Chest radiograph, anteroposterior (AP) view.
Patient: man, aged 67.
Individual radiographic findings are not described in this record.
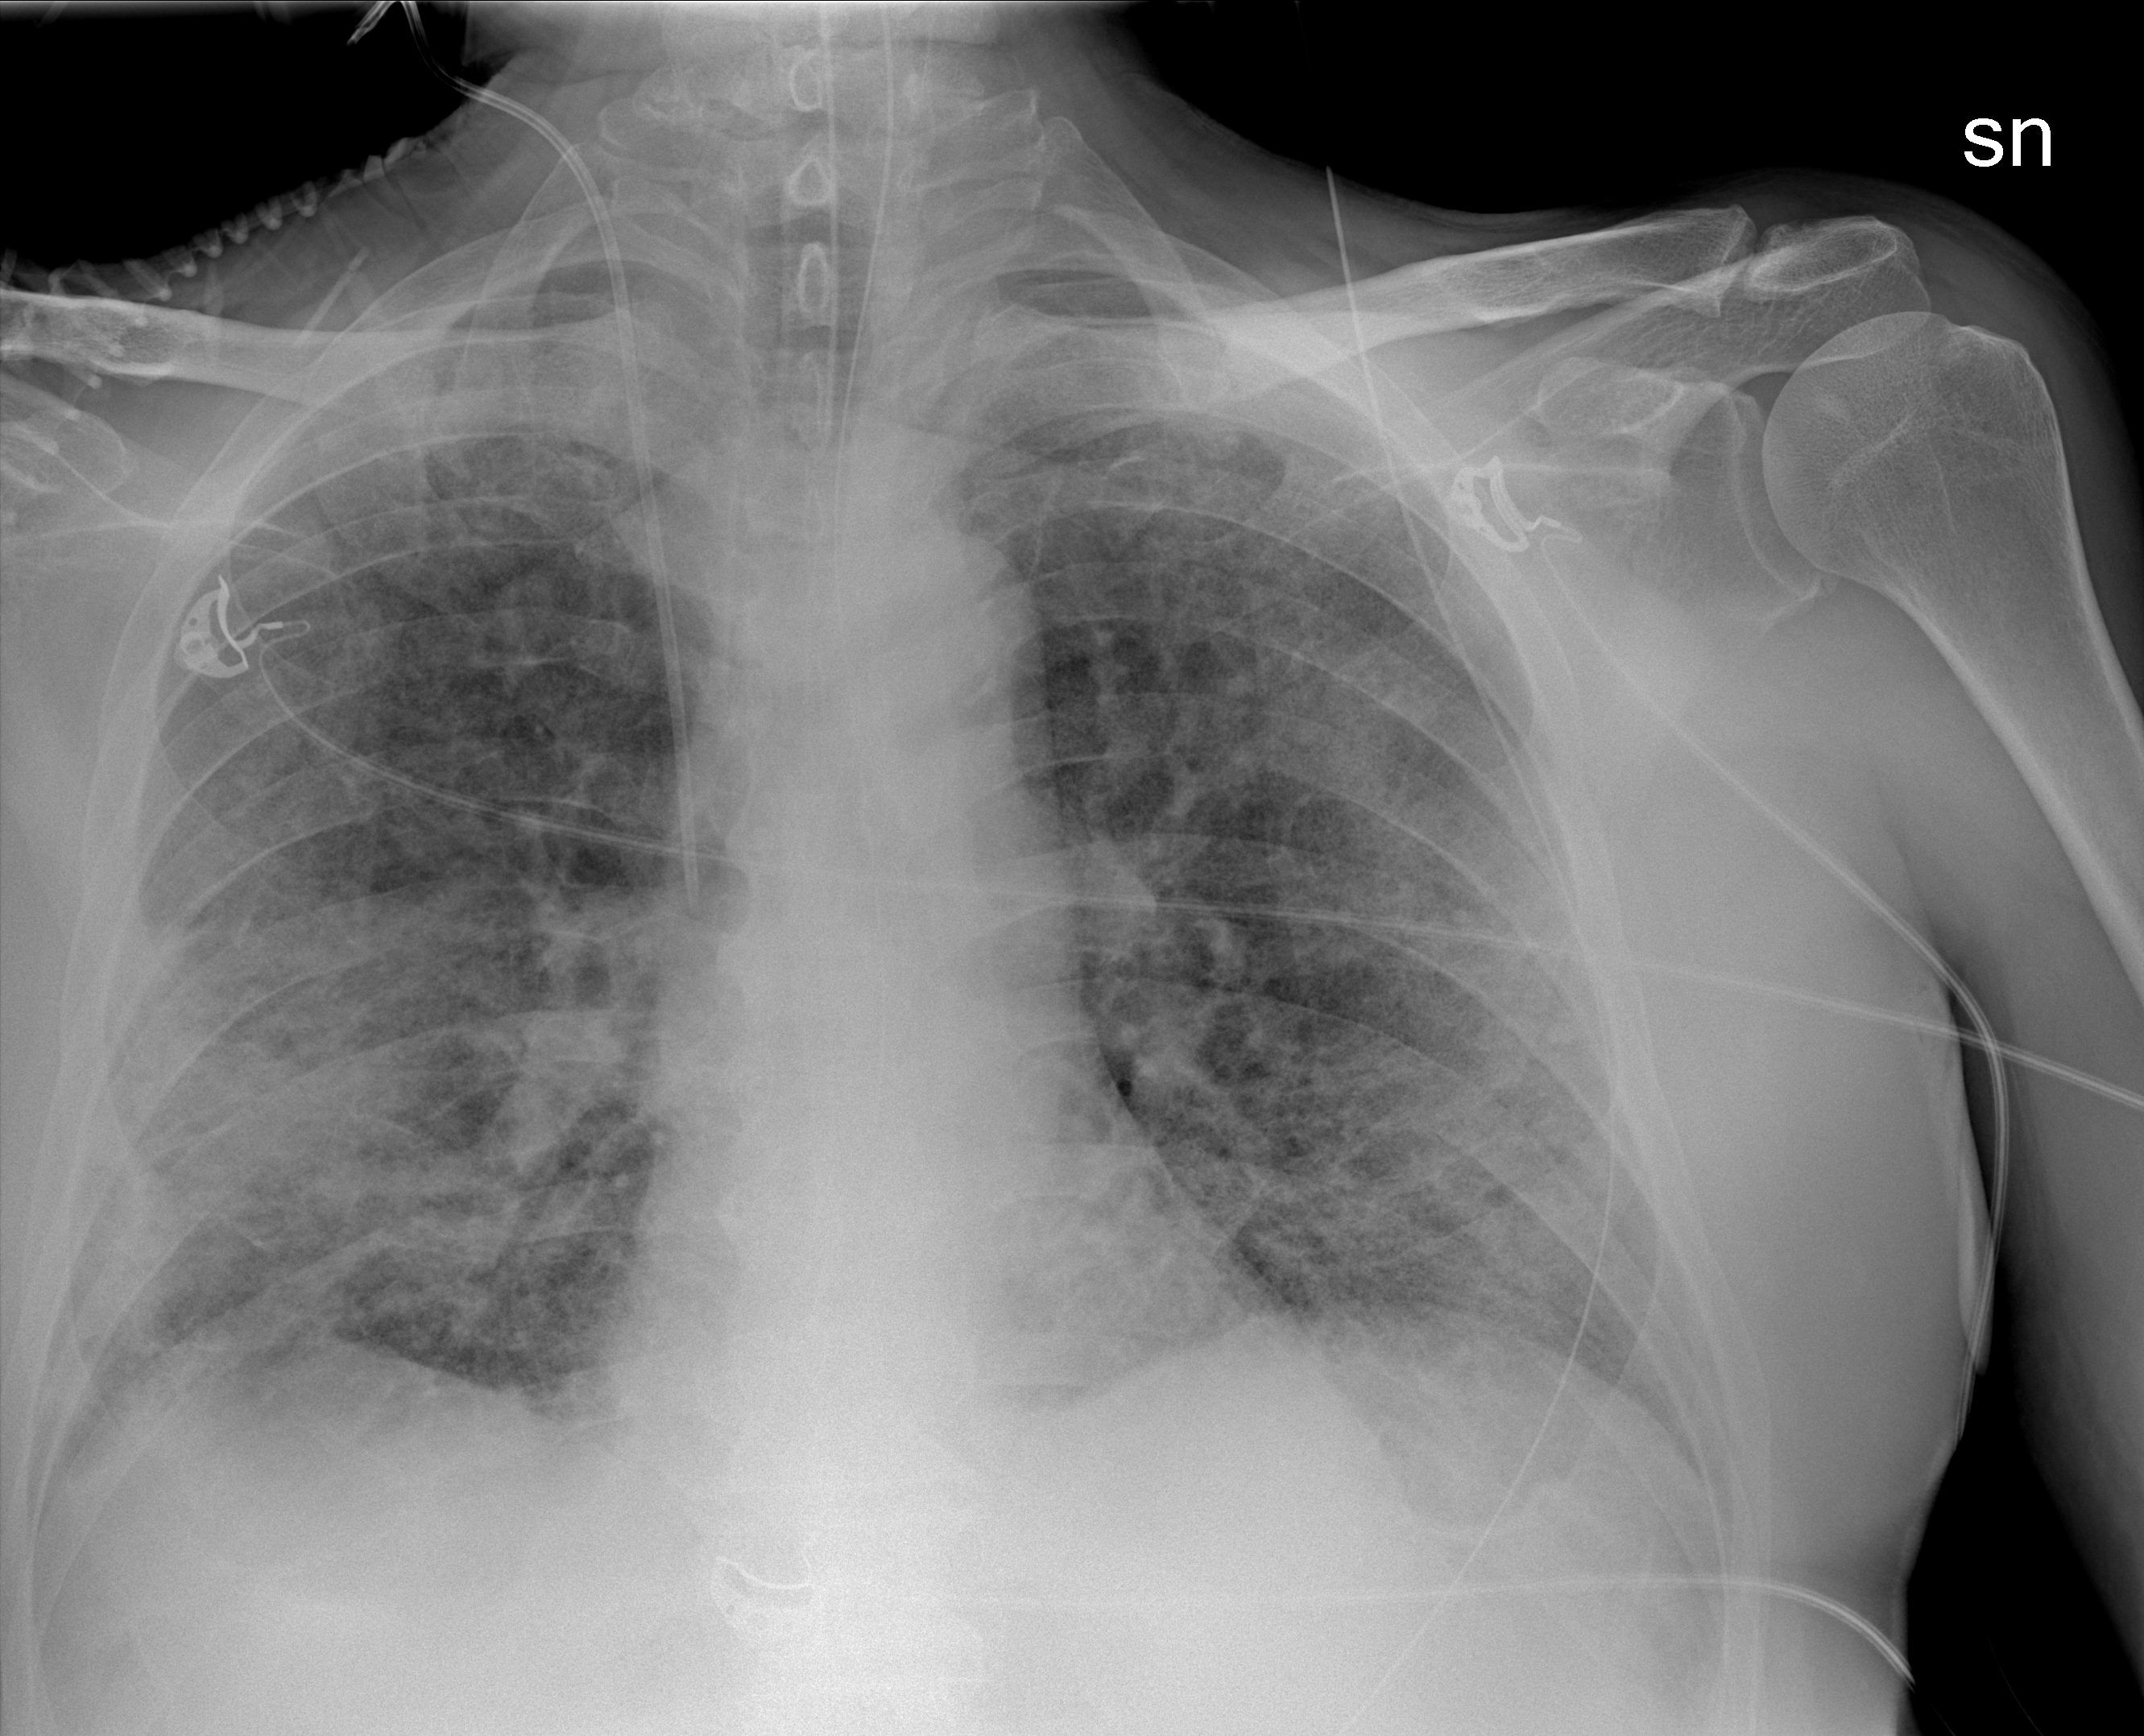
COVID-19 swab result:
Positive.
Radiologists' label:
Abnormal (finding recorded).